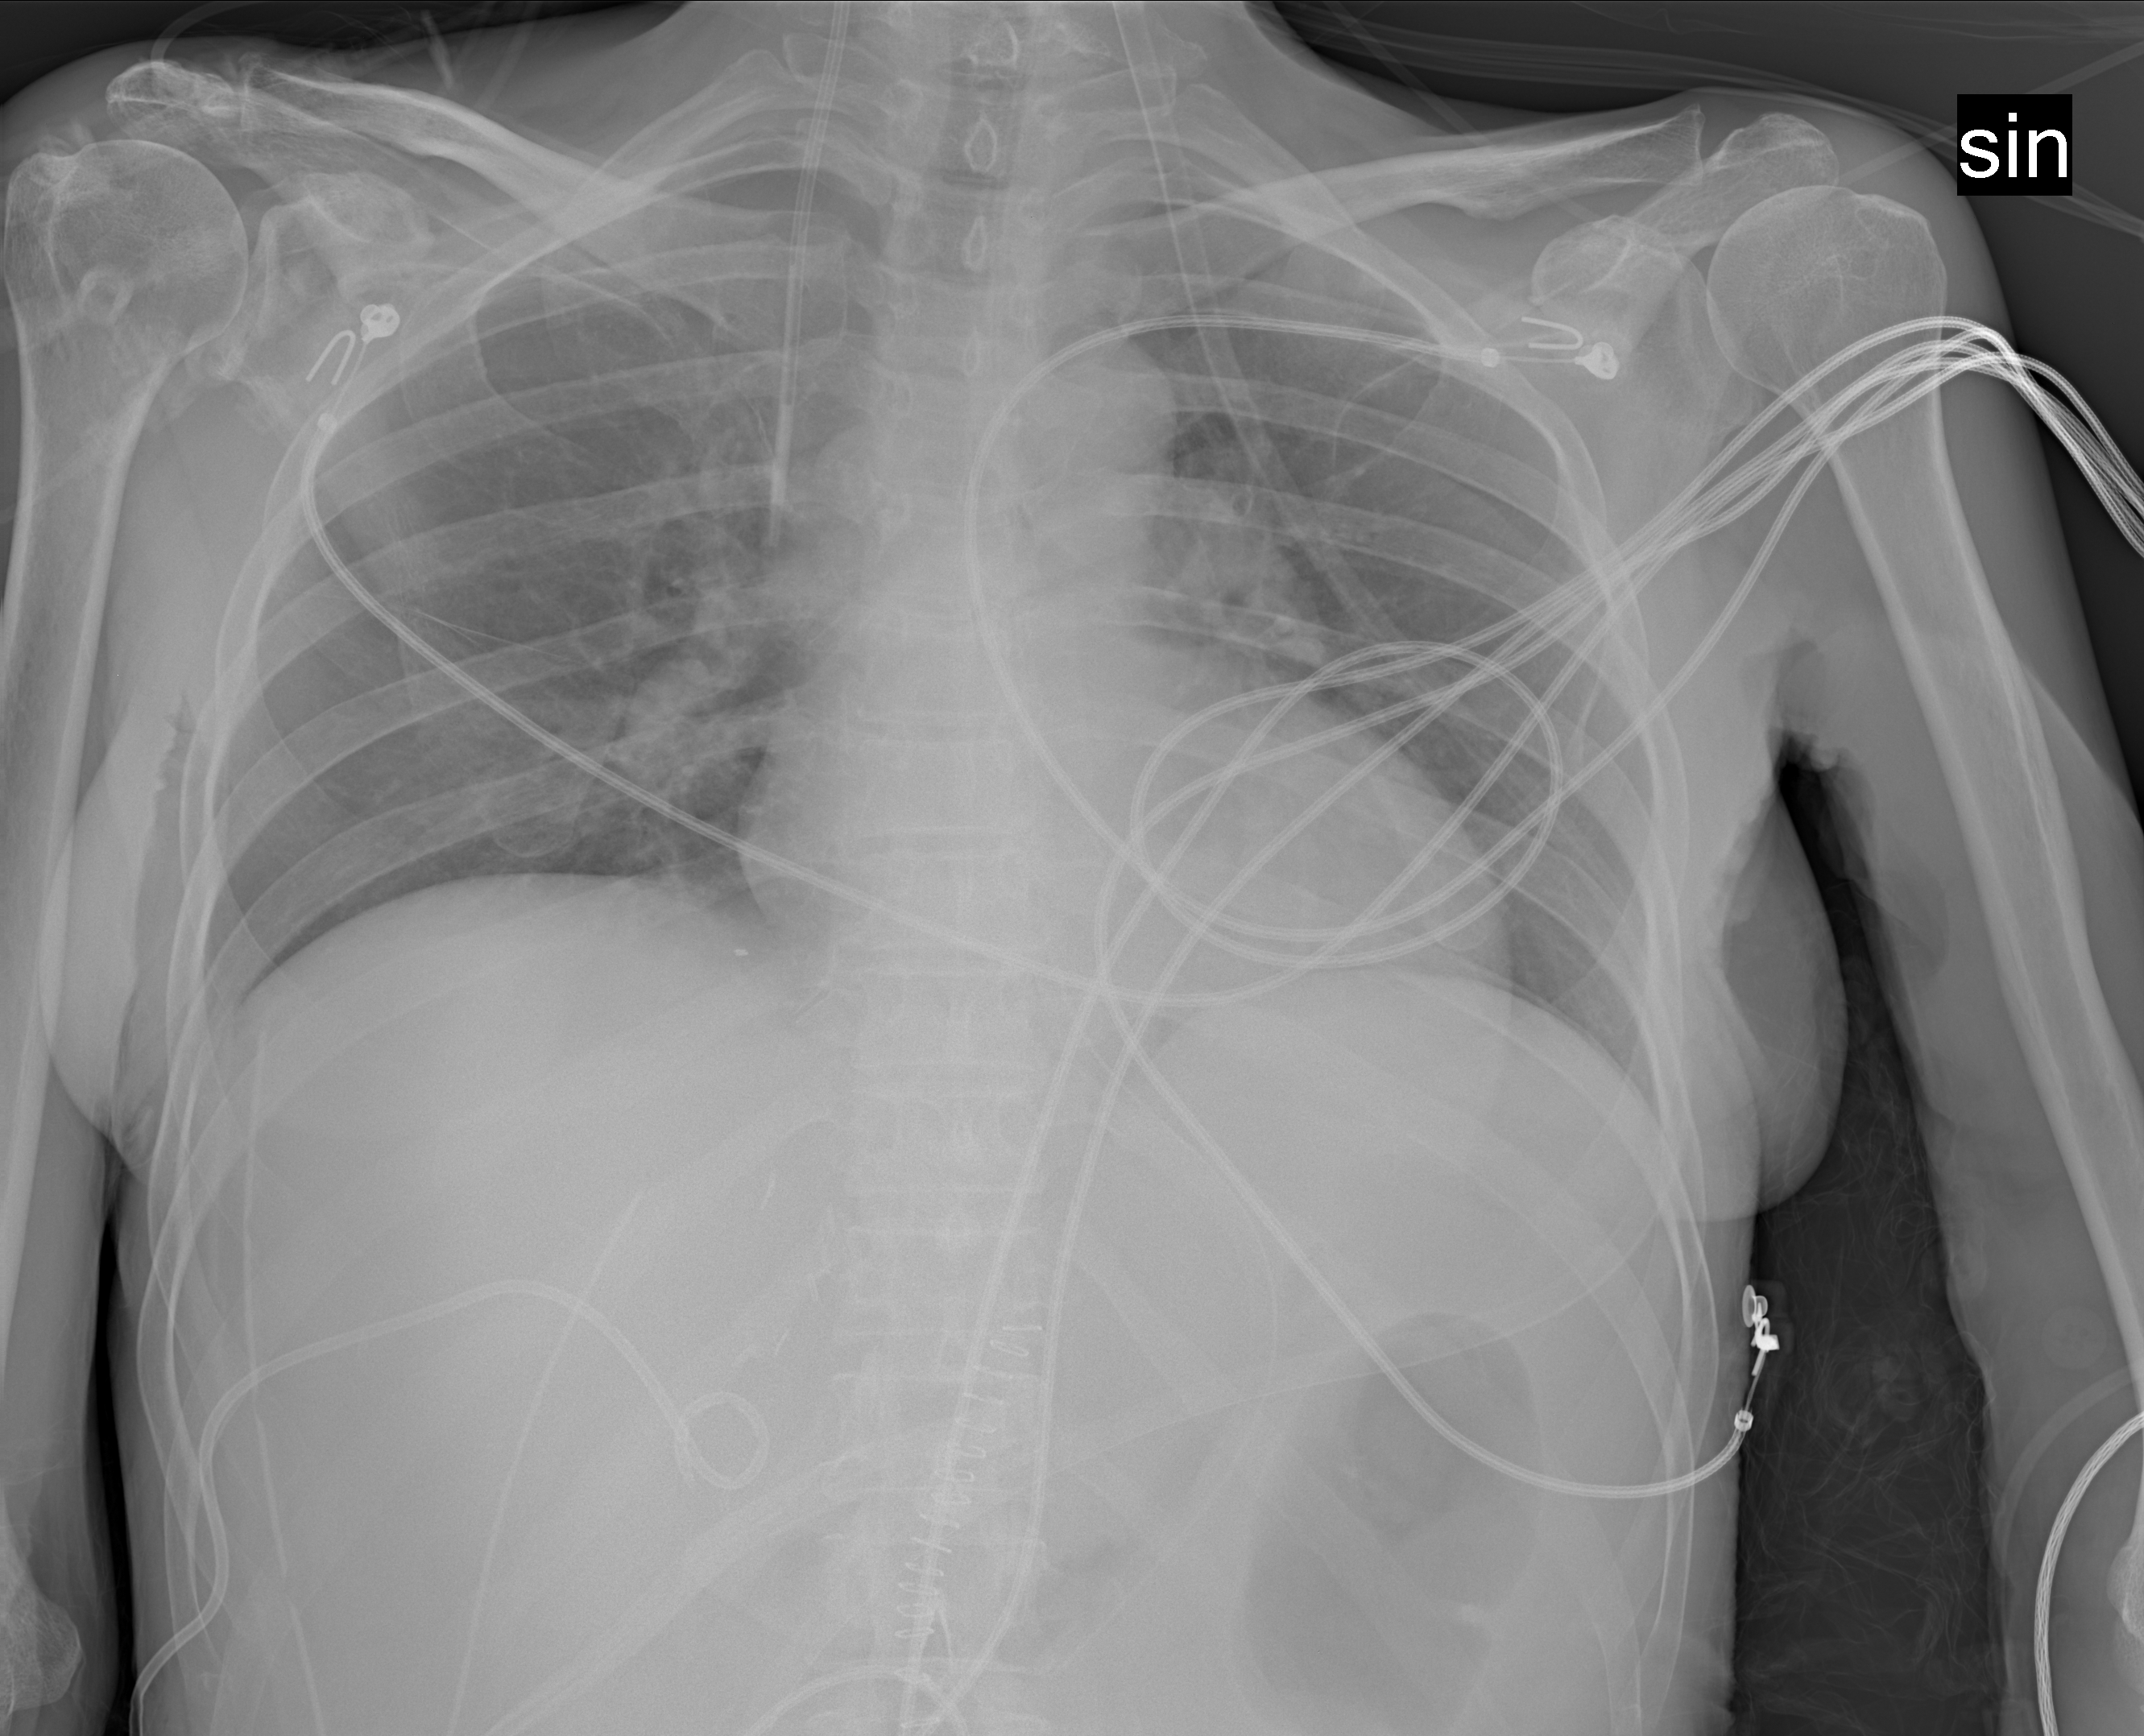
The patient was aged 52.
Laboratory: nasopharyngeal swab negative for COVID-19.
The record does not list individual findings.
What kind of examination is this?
Radiograph of the thorax.
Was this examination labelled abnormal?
No. Radiologists recorded no apparent lung abnormality.